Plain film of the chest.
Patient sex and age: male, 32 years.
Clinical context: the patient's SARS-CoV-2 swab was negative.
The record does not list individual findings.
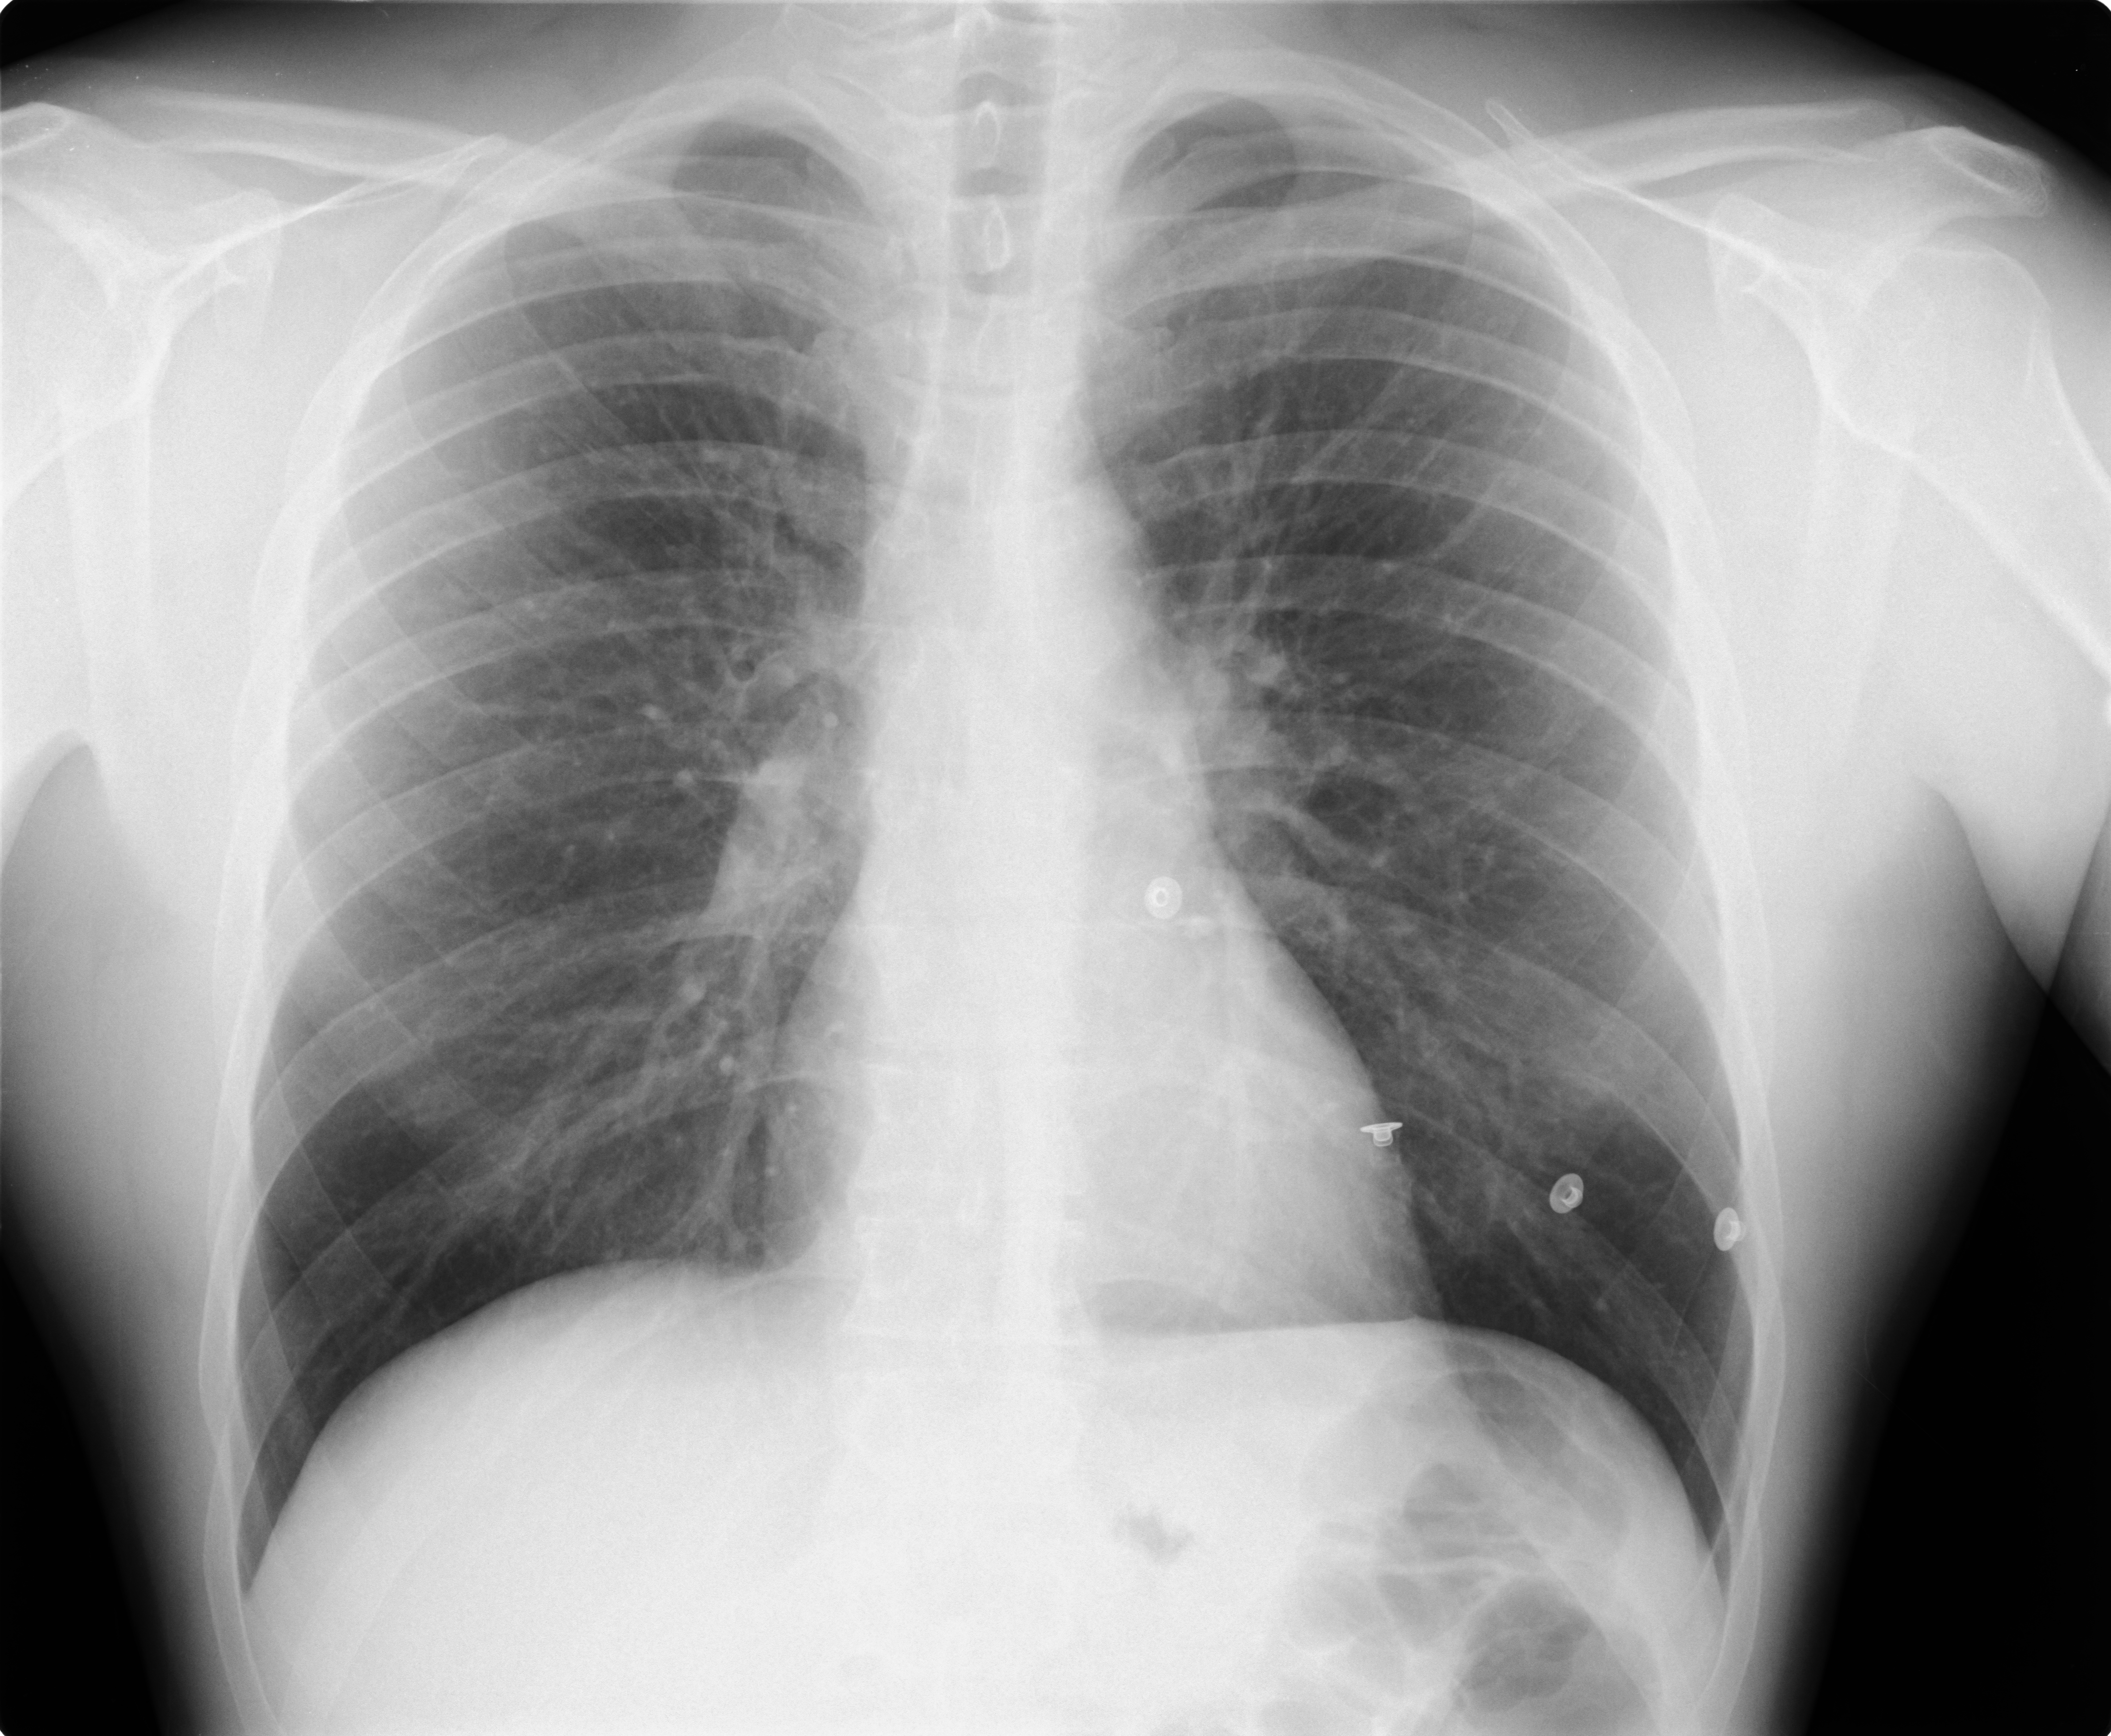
Review by radiologists found no apparent lung pathology.